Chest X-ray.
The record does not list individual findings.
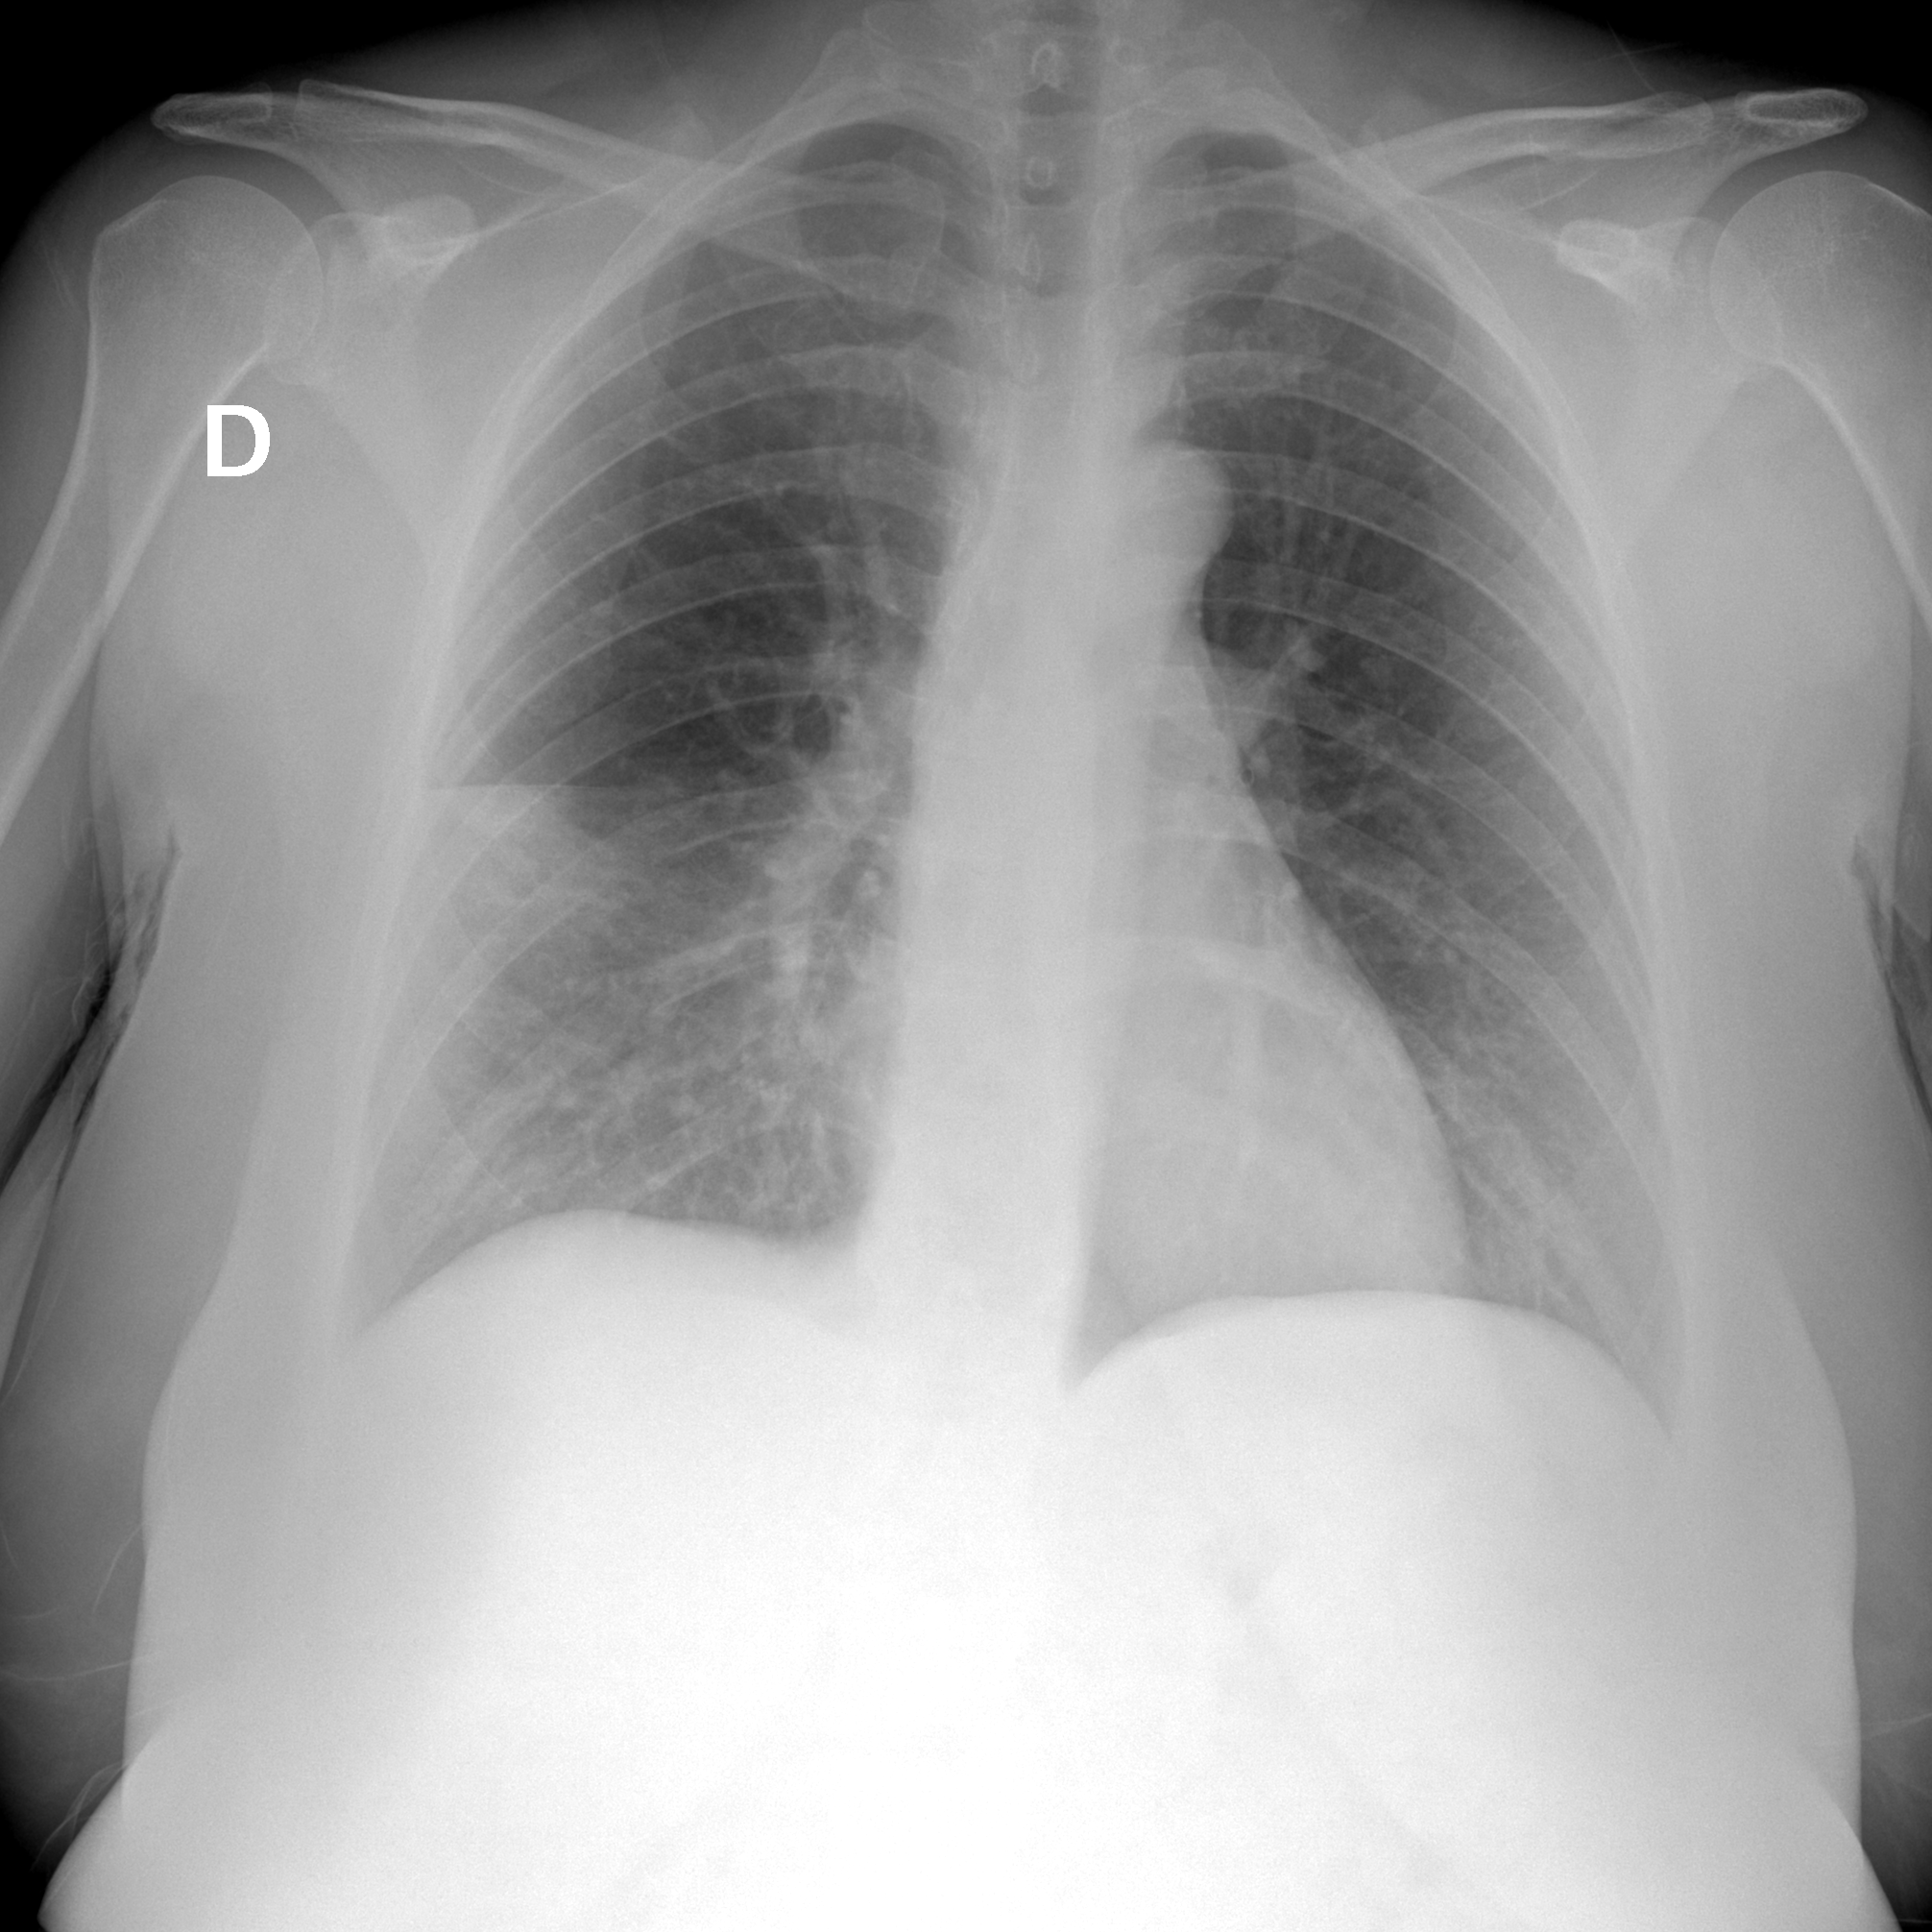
The nasopharyngeal swab was positive for SARS-CoV-2.